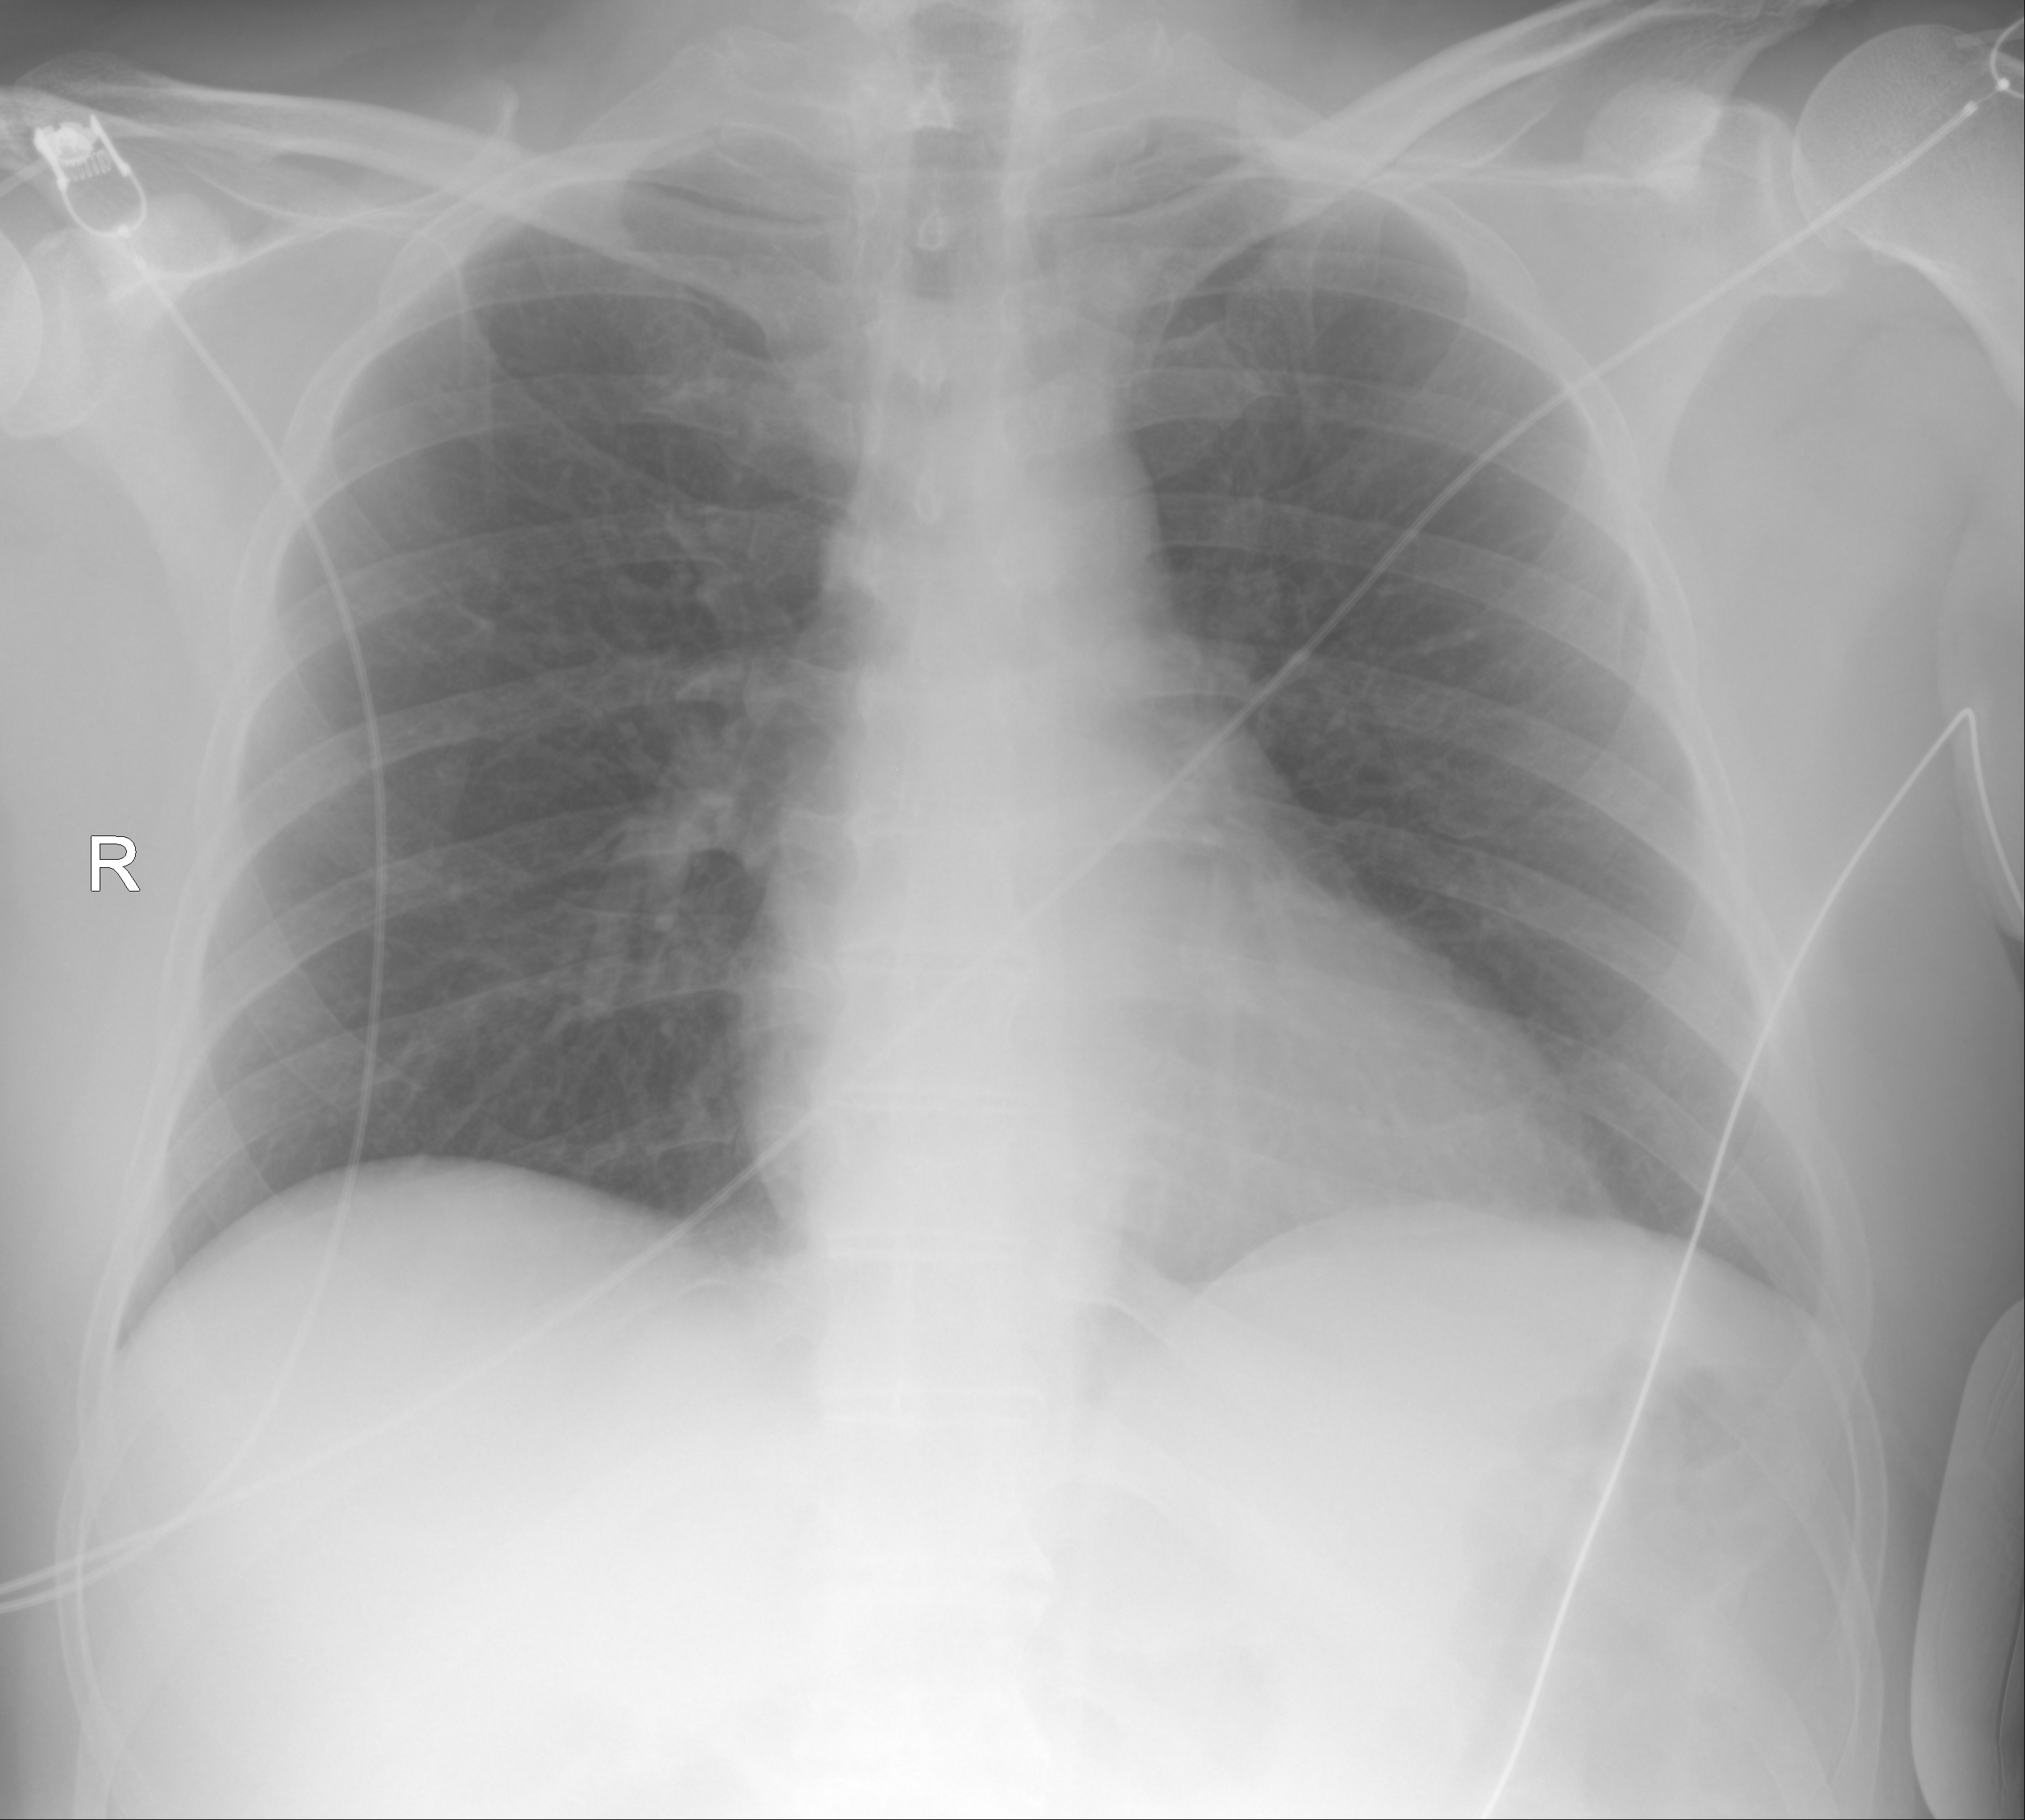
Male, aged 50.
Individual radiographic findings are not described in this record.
Chest X-ray, AP (anteroposterior) projection.
SARS-CoV-2 swab:
Negative.